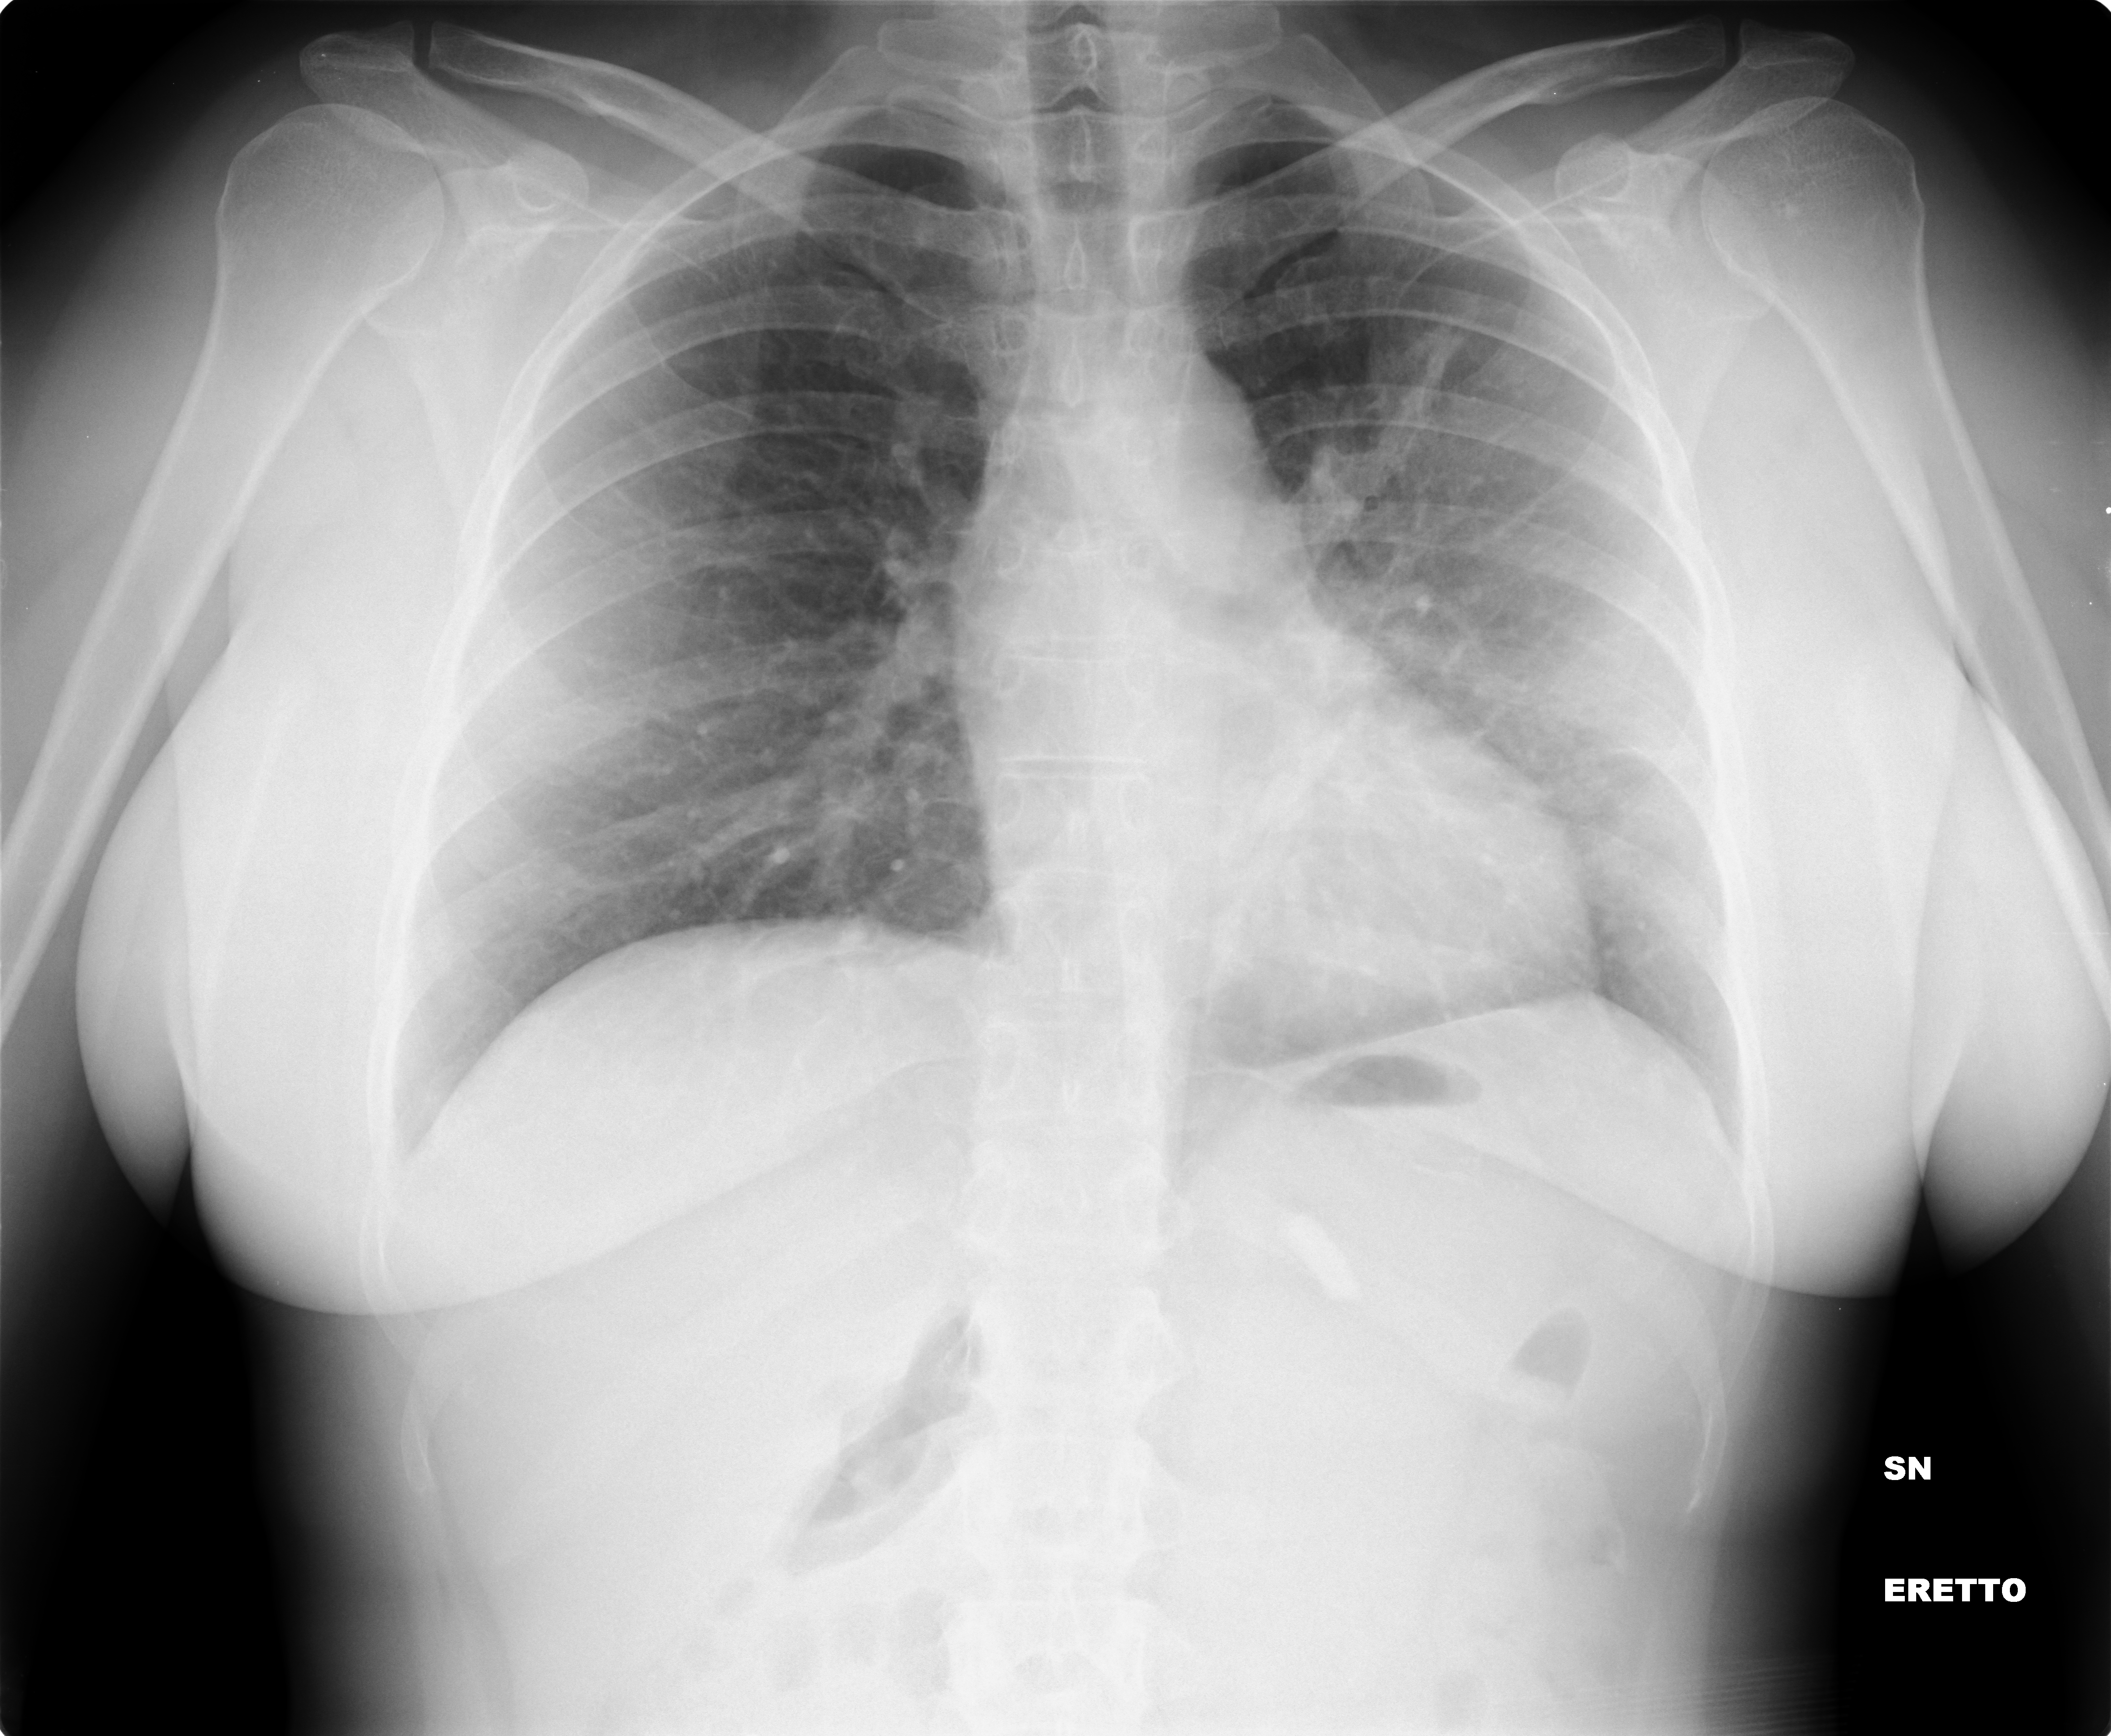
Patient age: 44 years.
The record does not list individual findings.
{
  "exam": "CXR",
  "sex": "female",
  "covid19_swab": "positive (virus detected)",
  "radiologist_review": "abnormal (finding recorded)"
}